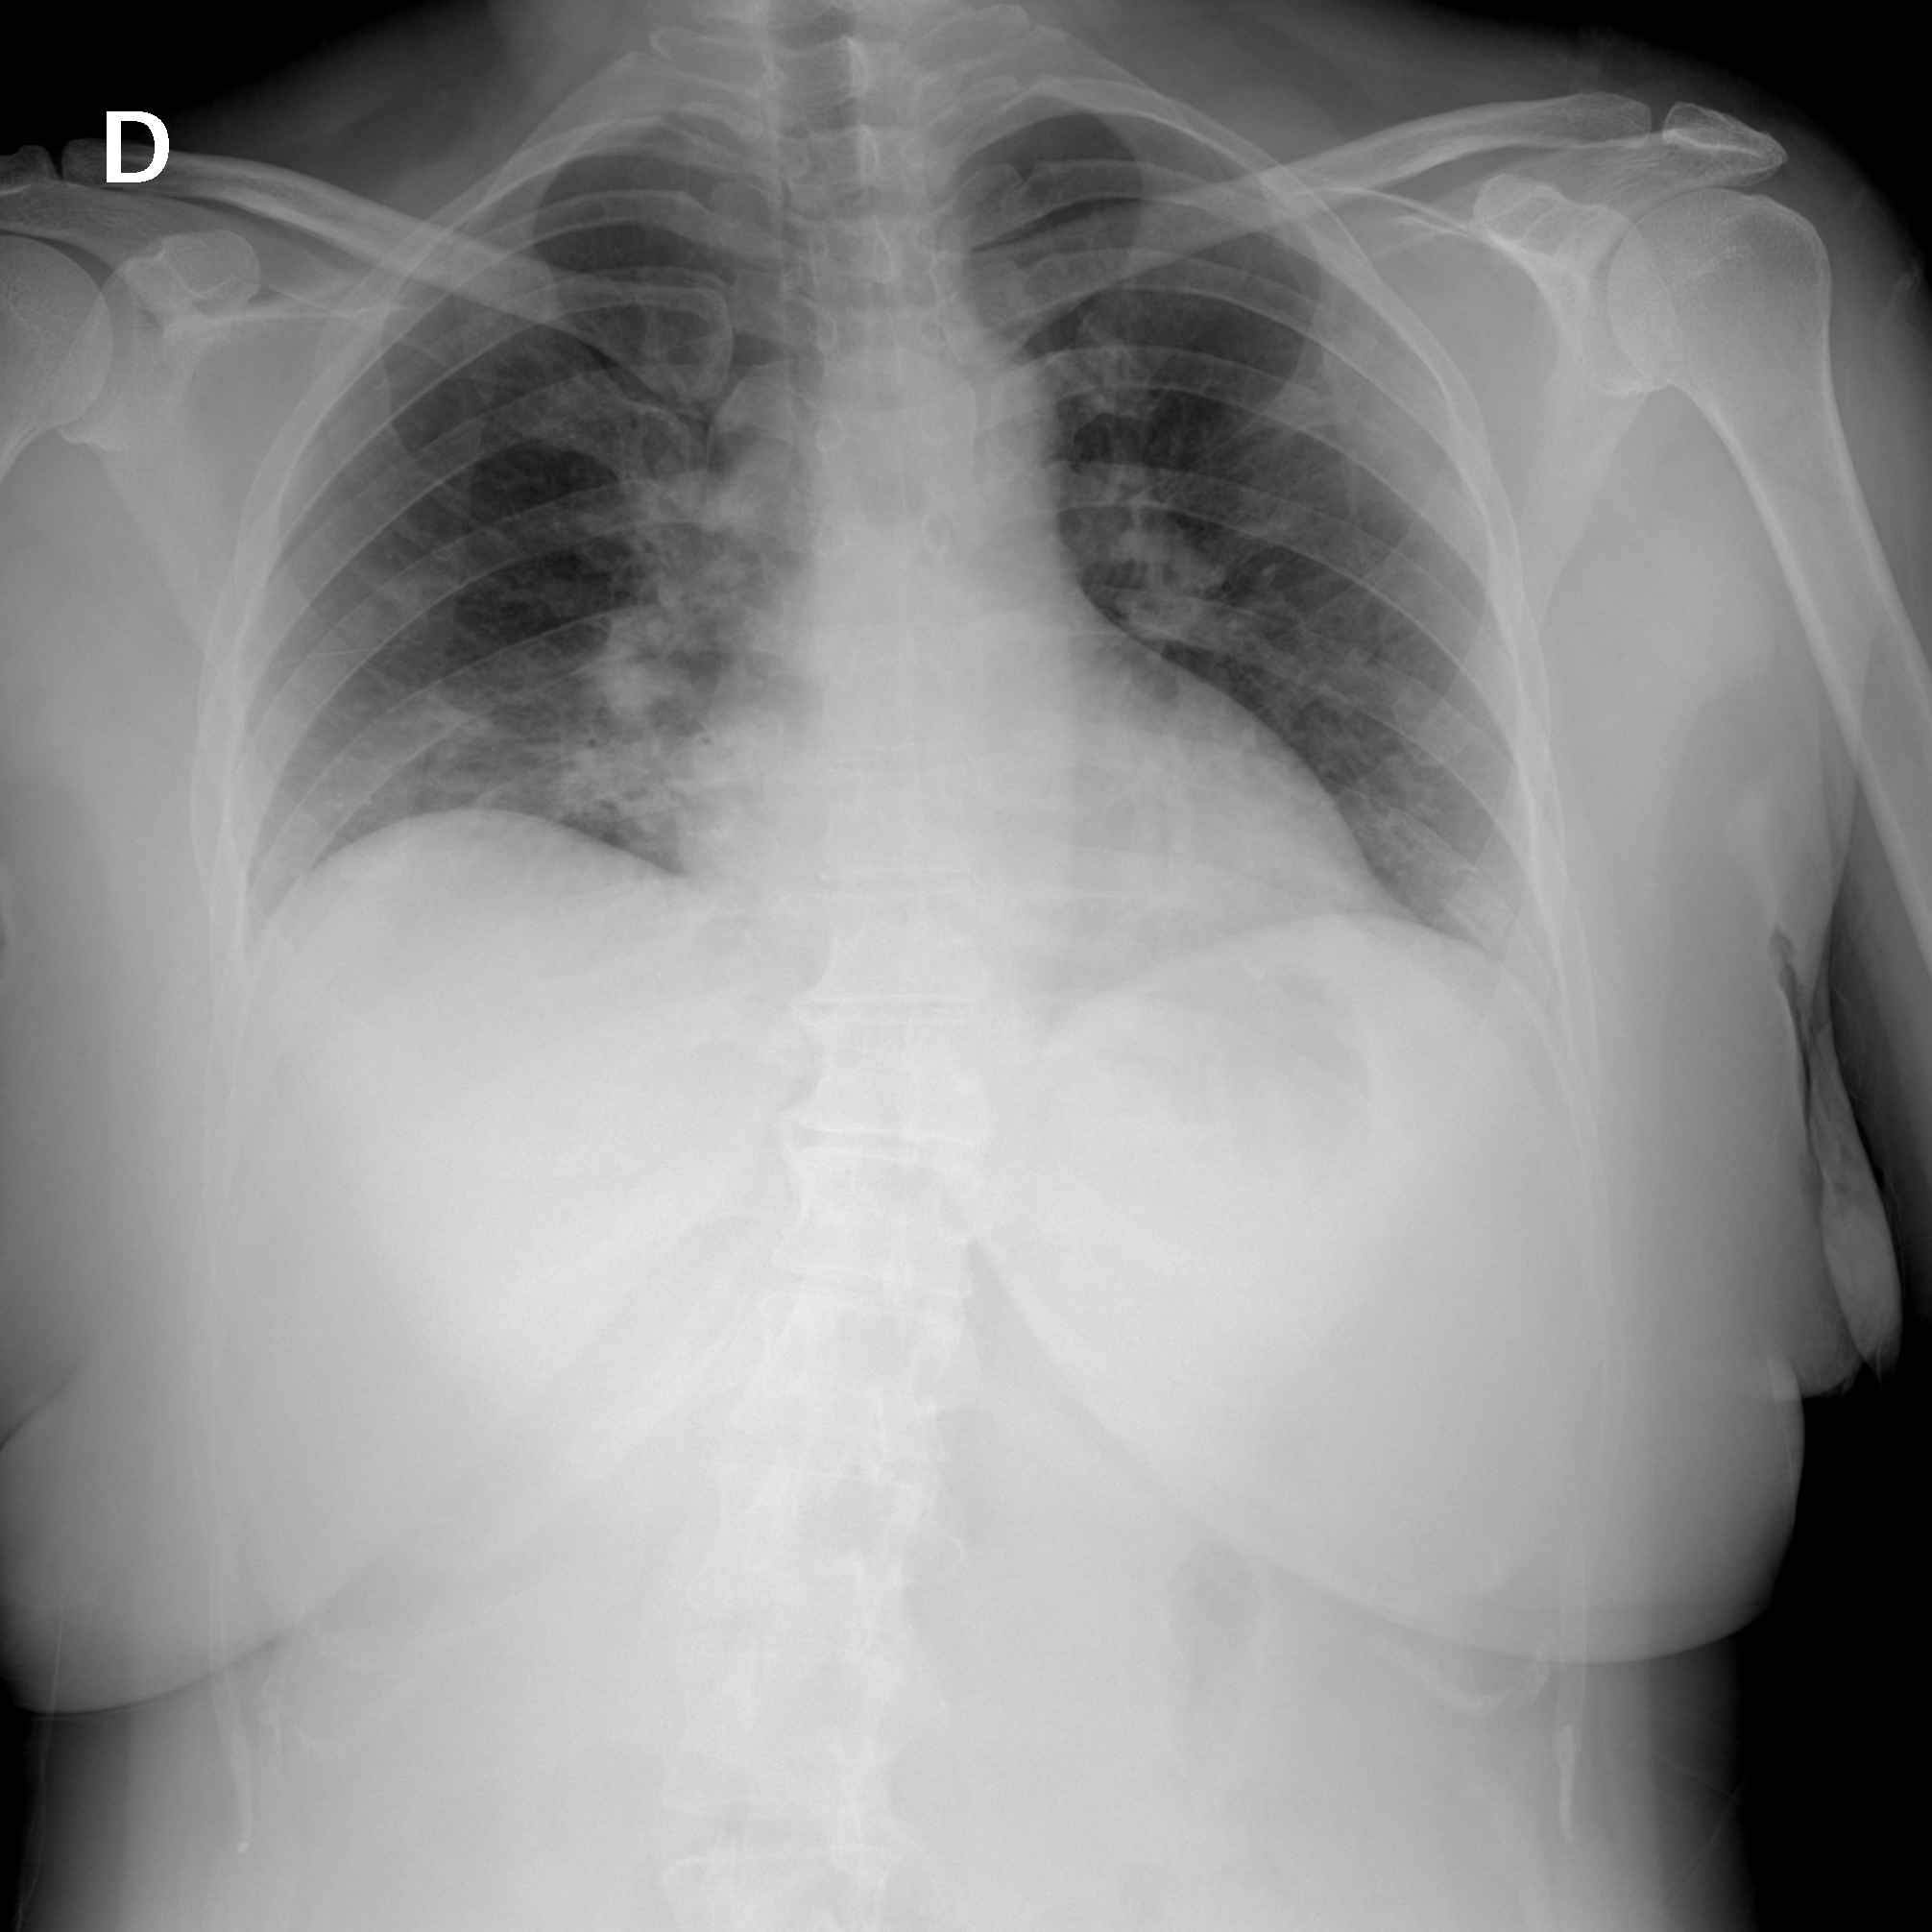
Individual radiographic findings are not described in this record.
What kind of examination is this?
Radiograph of the thorax, AP projection.
A nasopharyngeal swab confirmed SARS-CoV-2 infection in this patient.